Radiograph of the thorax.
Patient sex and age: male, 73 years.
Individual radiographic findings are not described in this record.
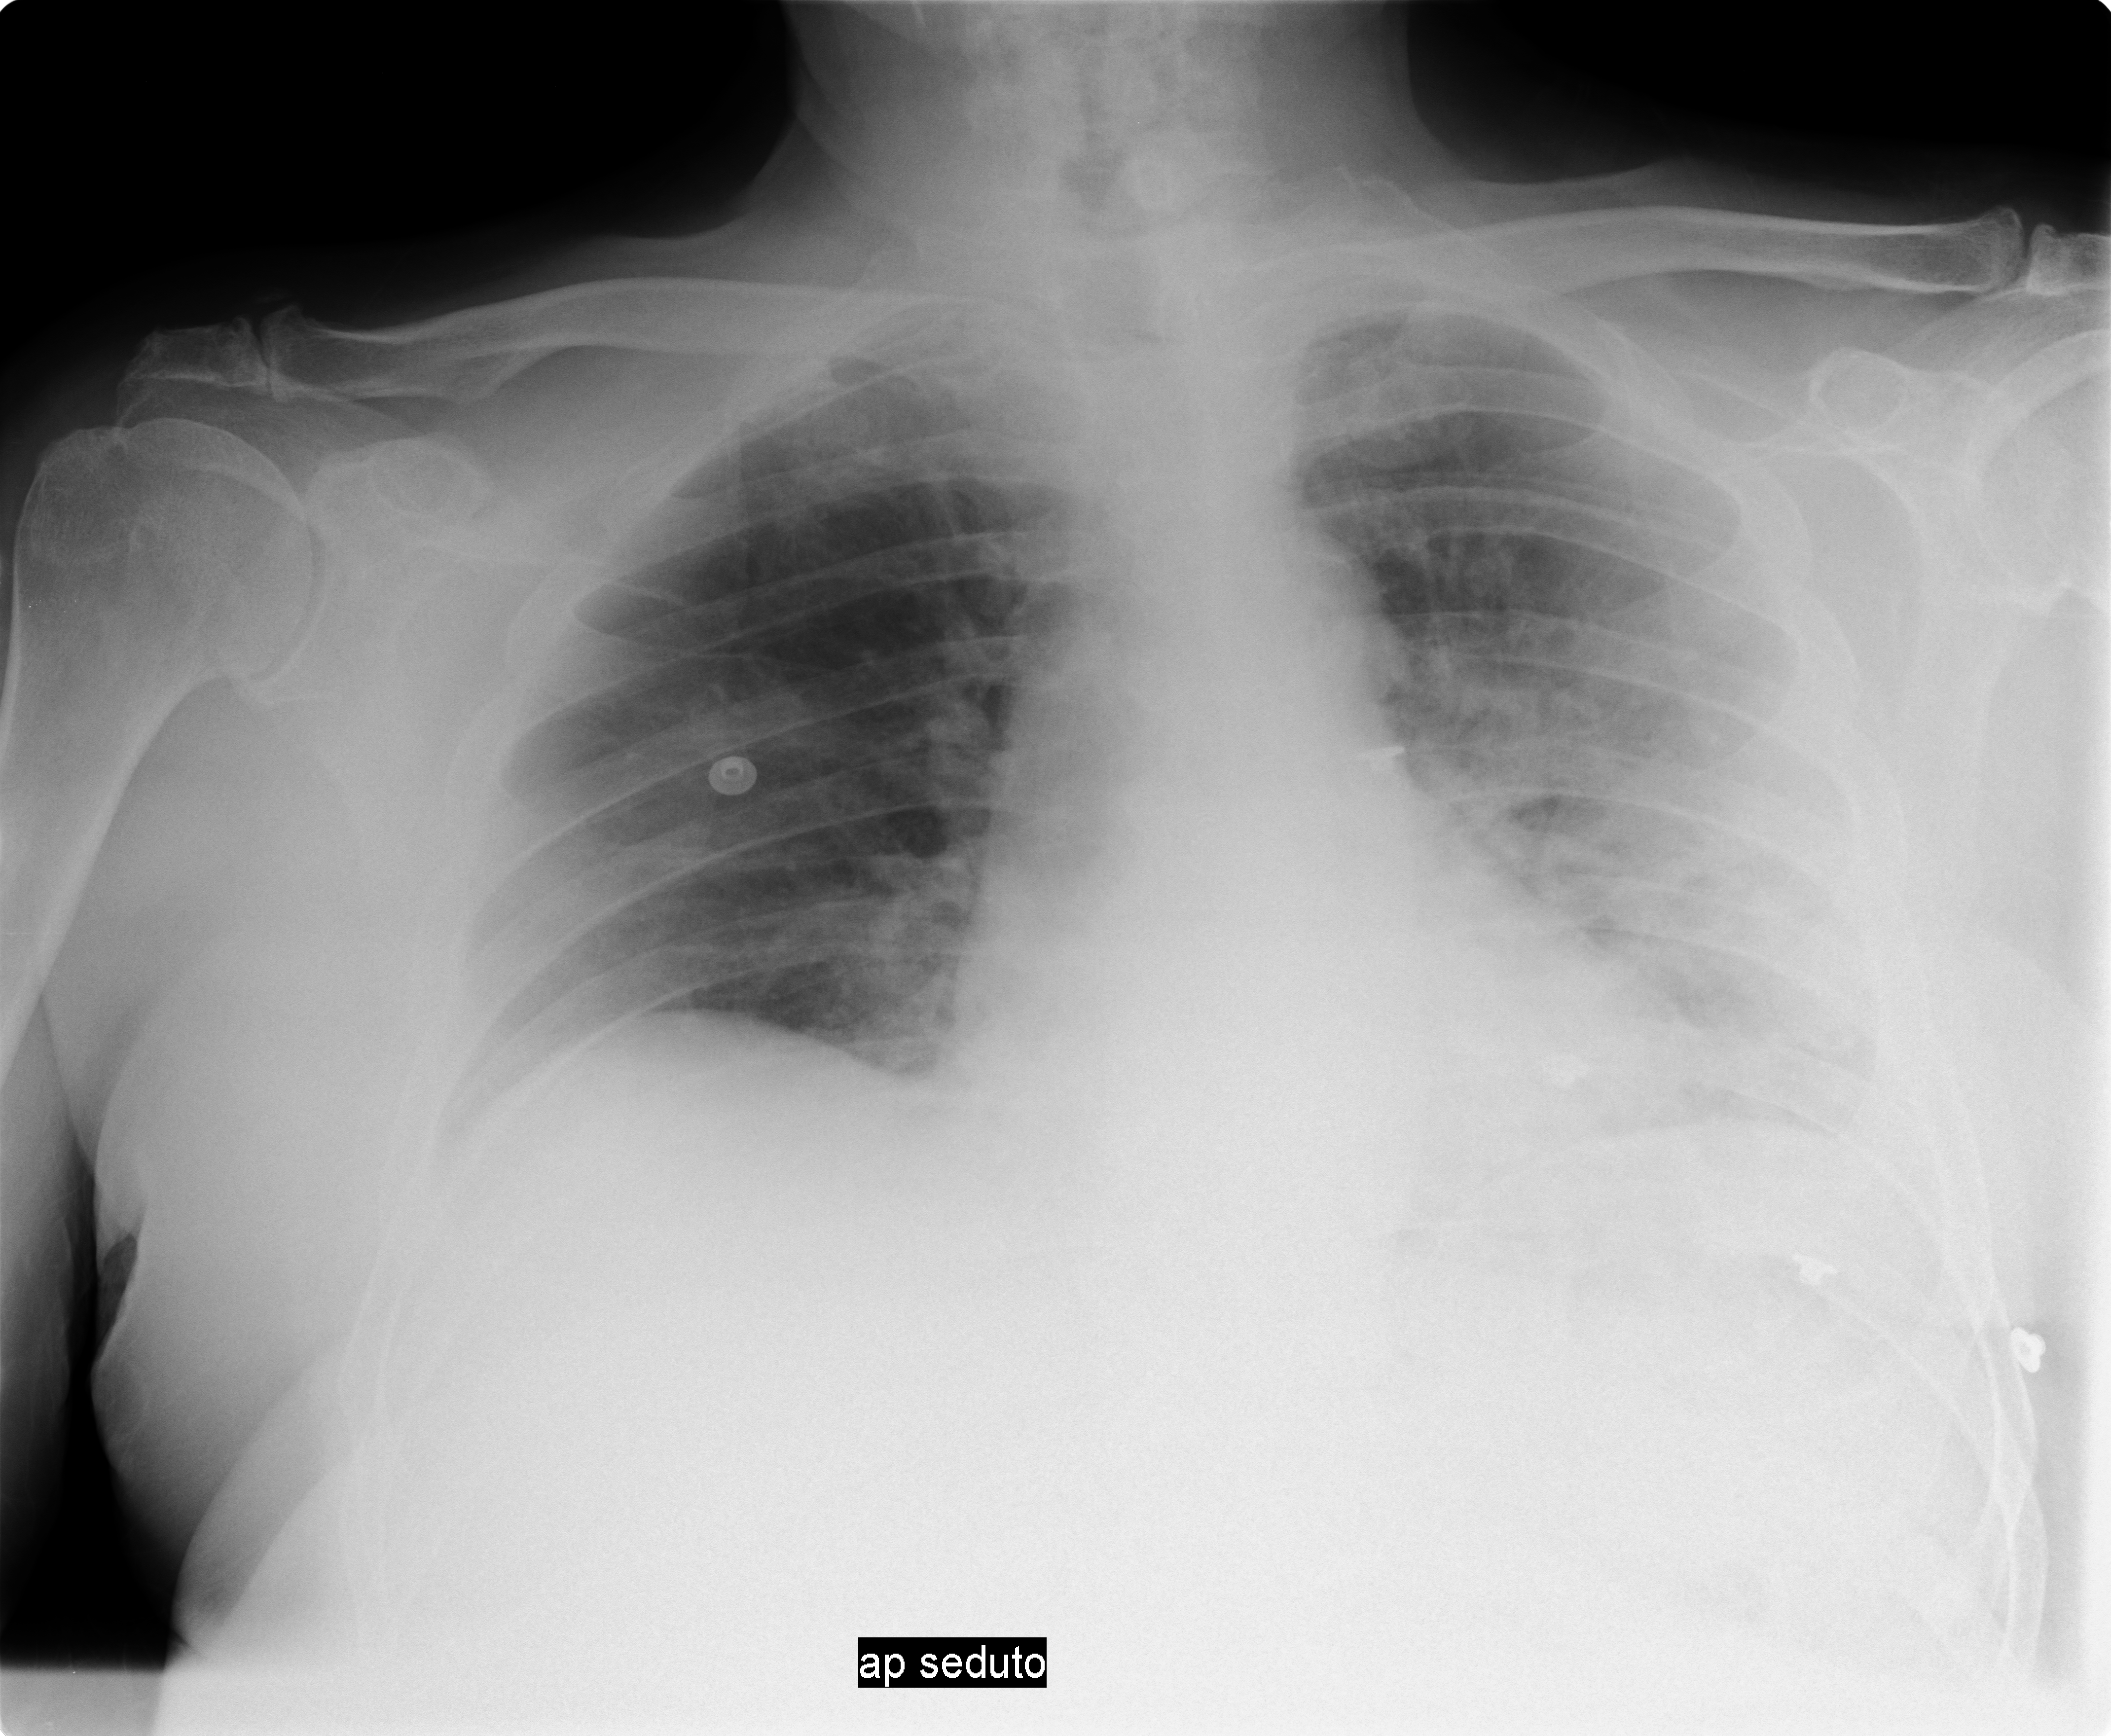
The nasopharyngeal swab was positive for SARS-CoV-2.
Radiologists recorded an abnormal finding.